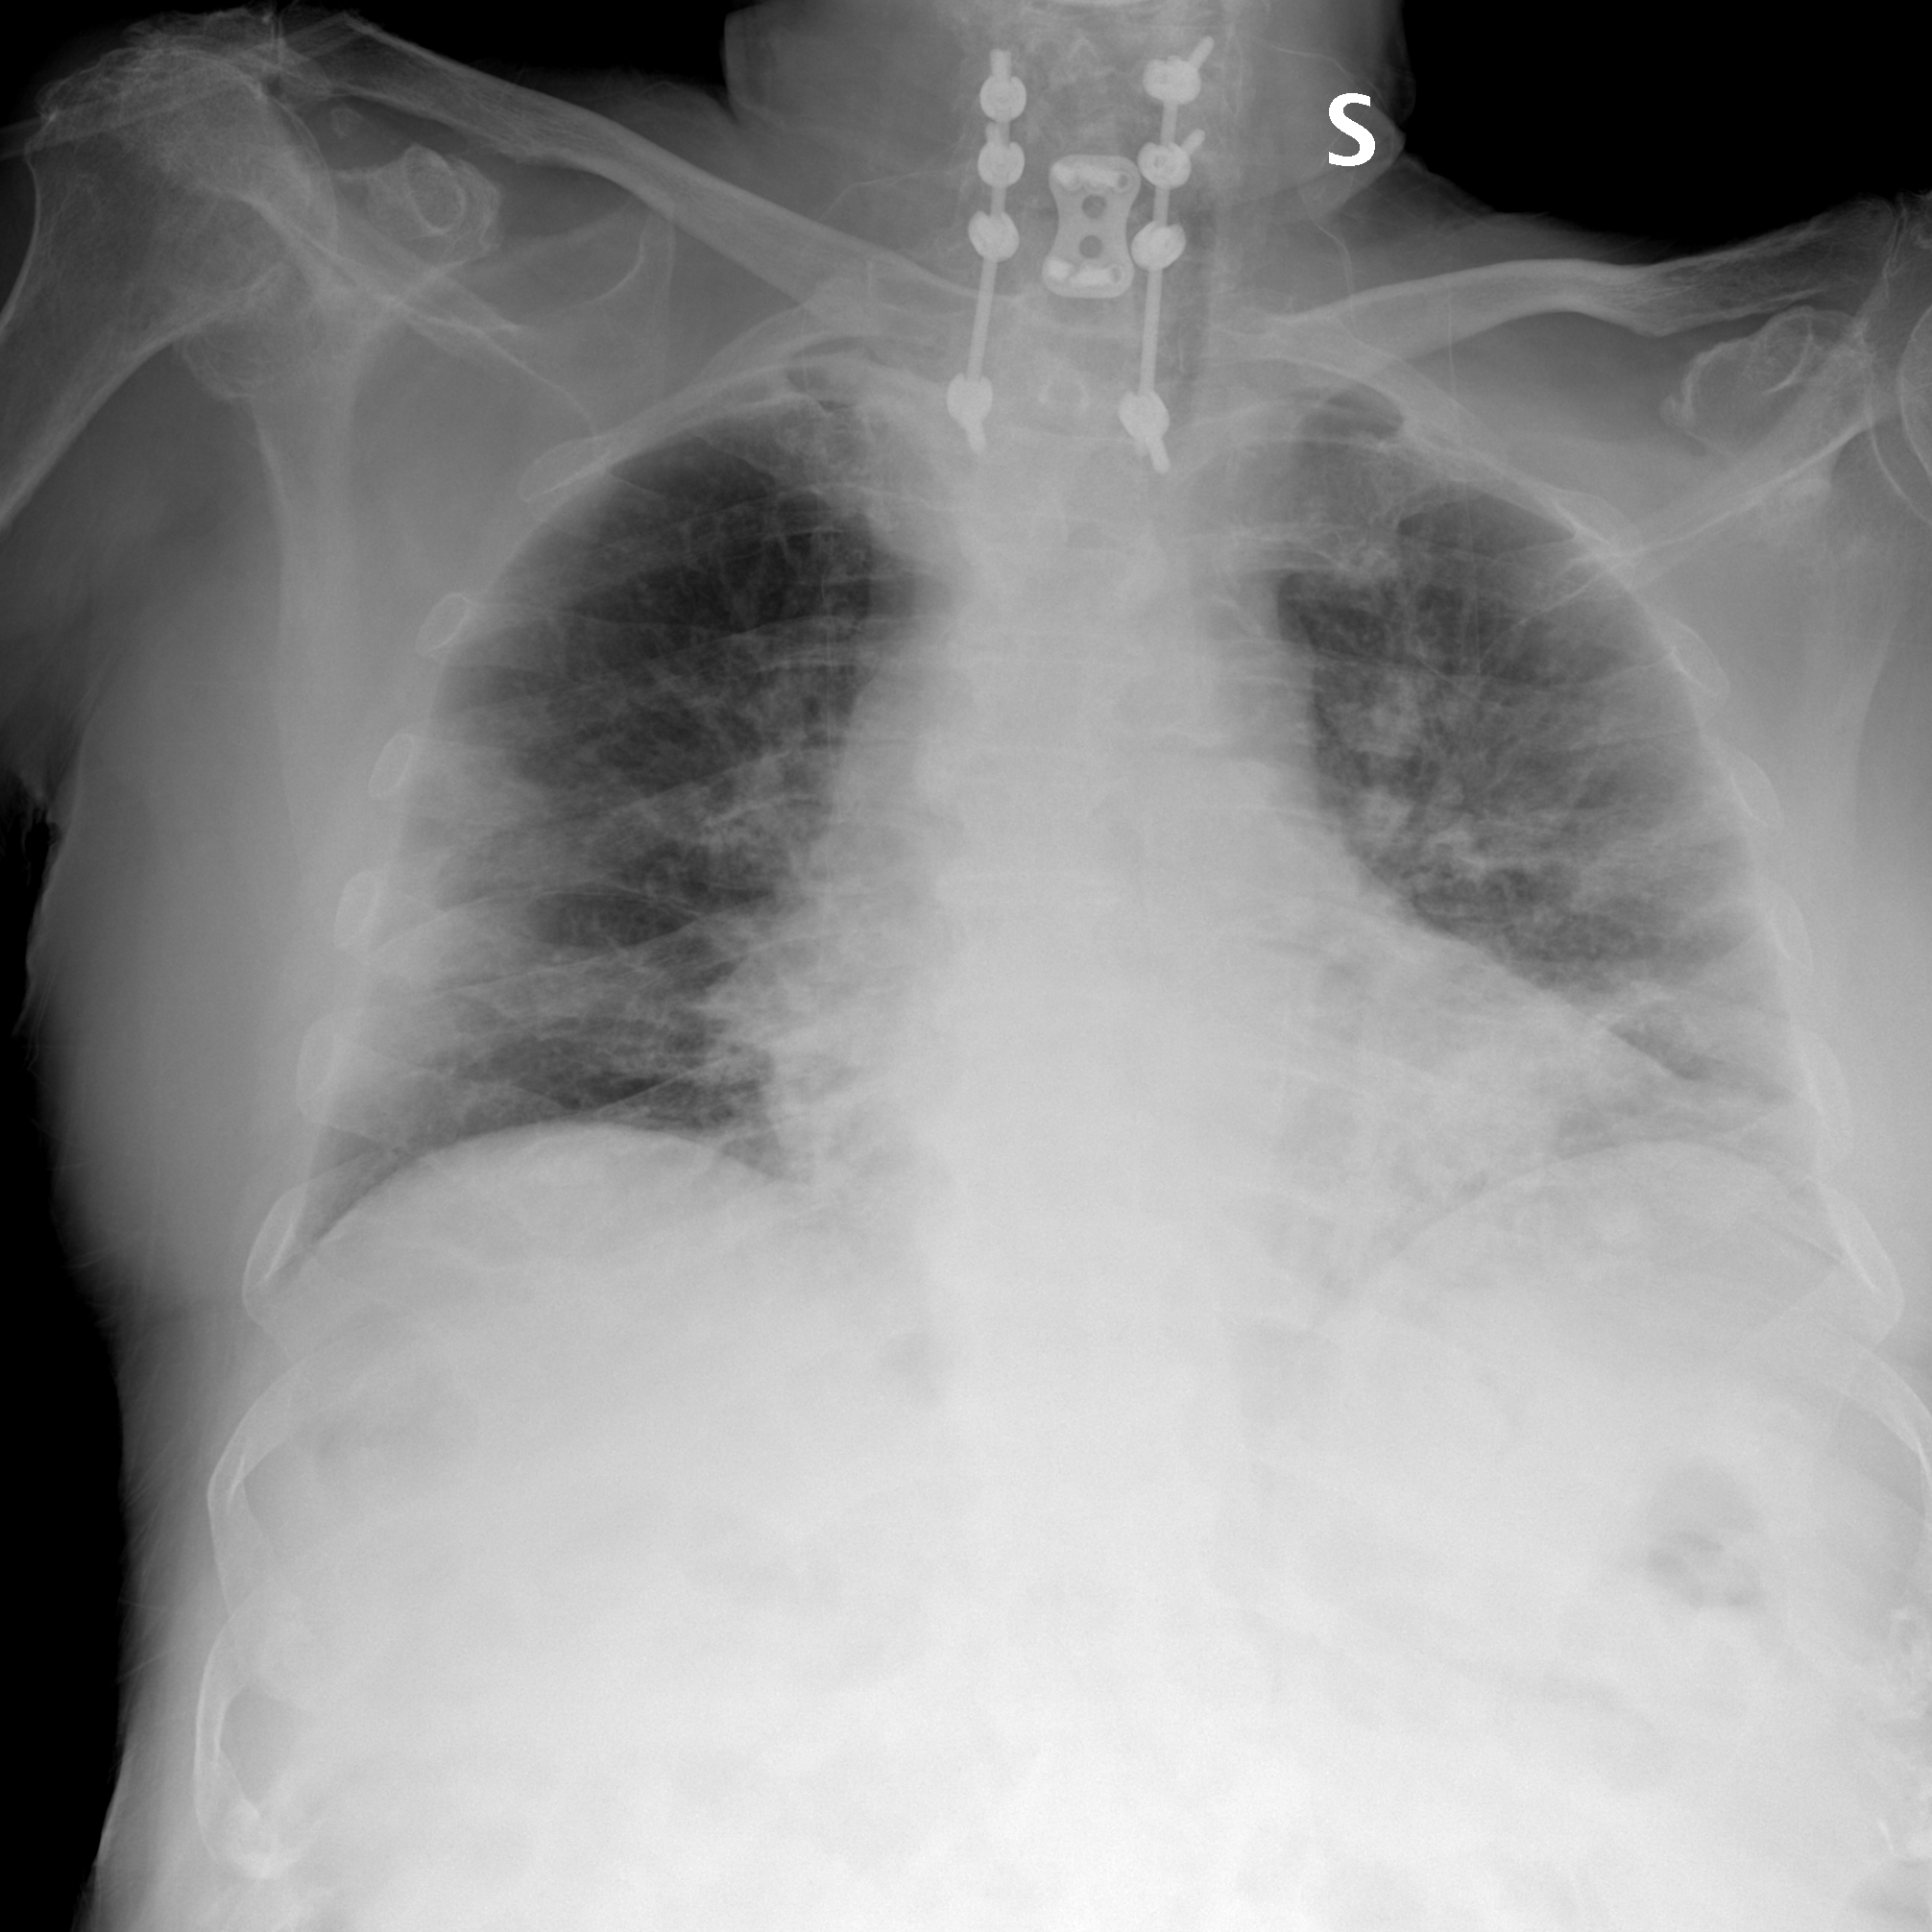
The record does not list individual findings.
Plain film of the chest, AP (anteroposterior) view.
The patient tested positive for COVID-19 on a nasopharyngeal swab.